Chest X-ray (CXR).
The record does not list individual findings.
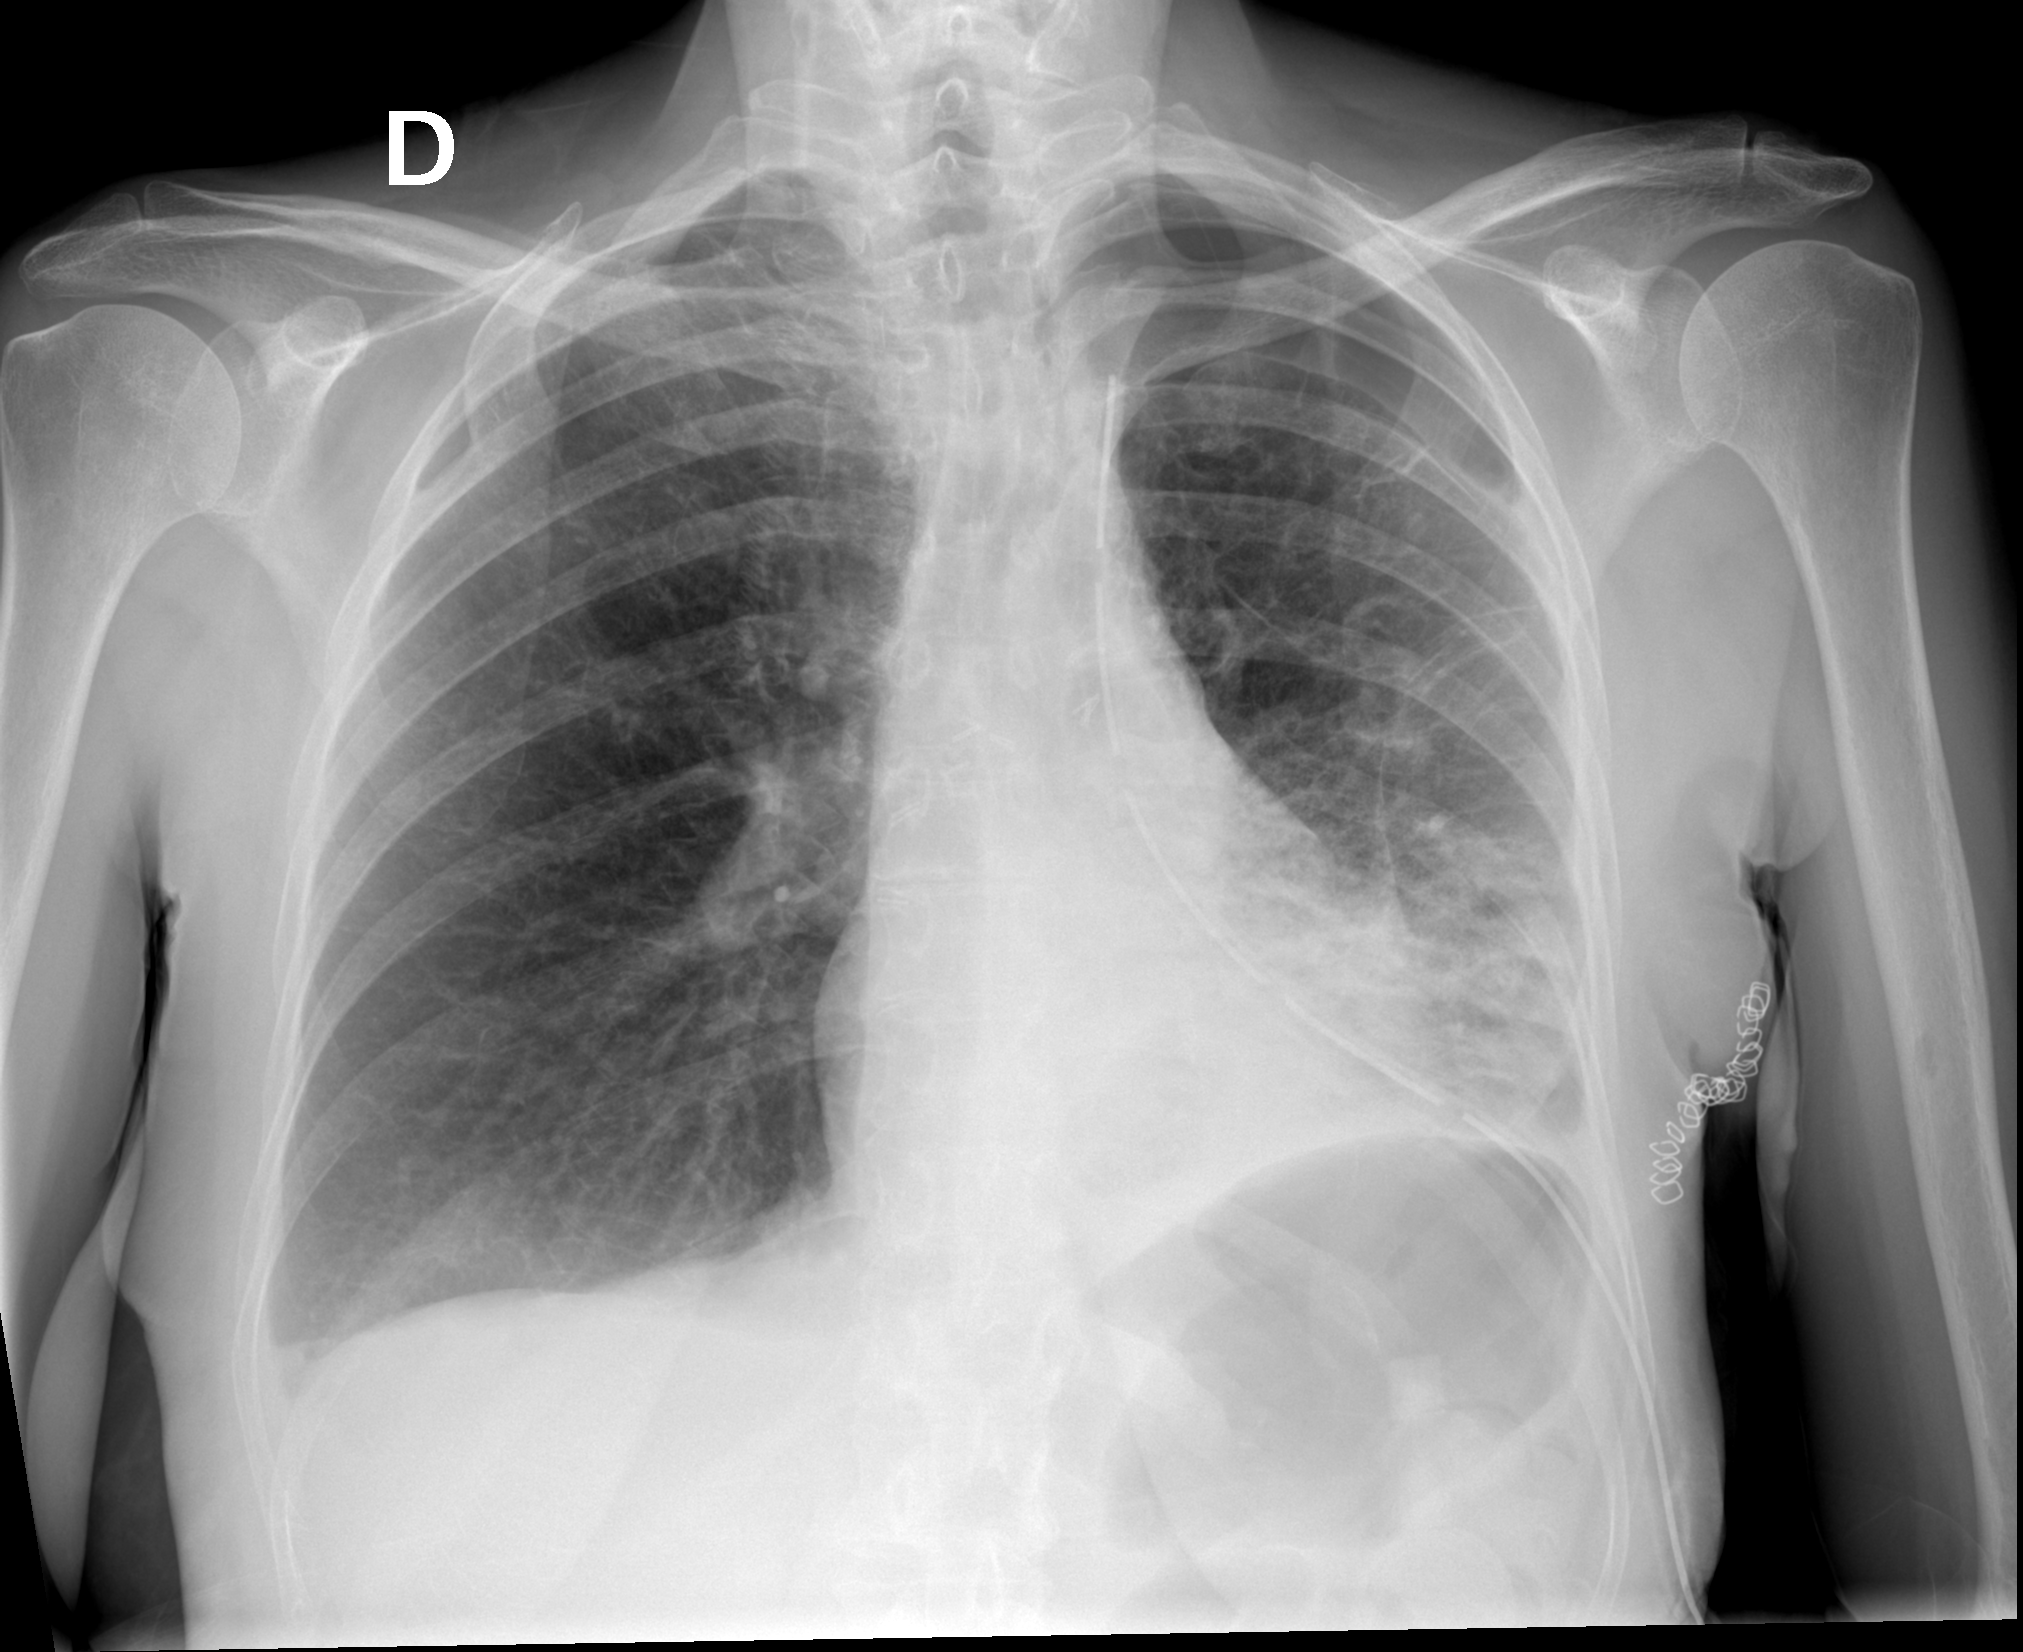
The patient tested negative for COVID-19 on a nasopharyngeal swab.
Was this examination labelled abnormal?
Yes. At least one radiological finding was recorded.